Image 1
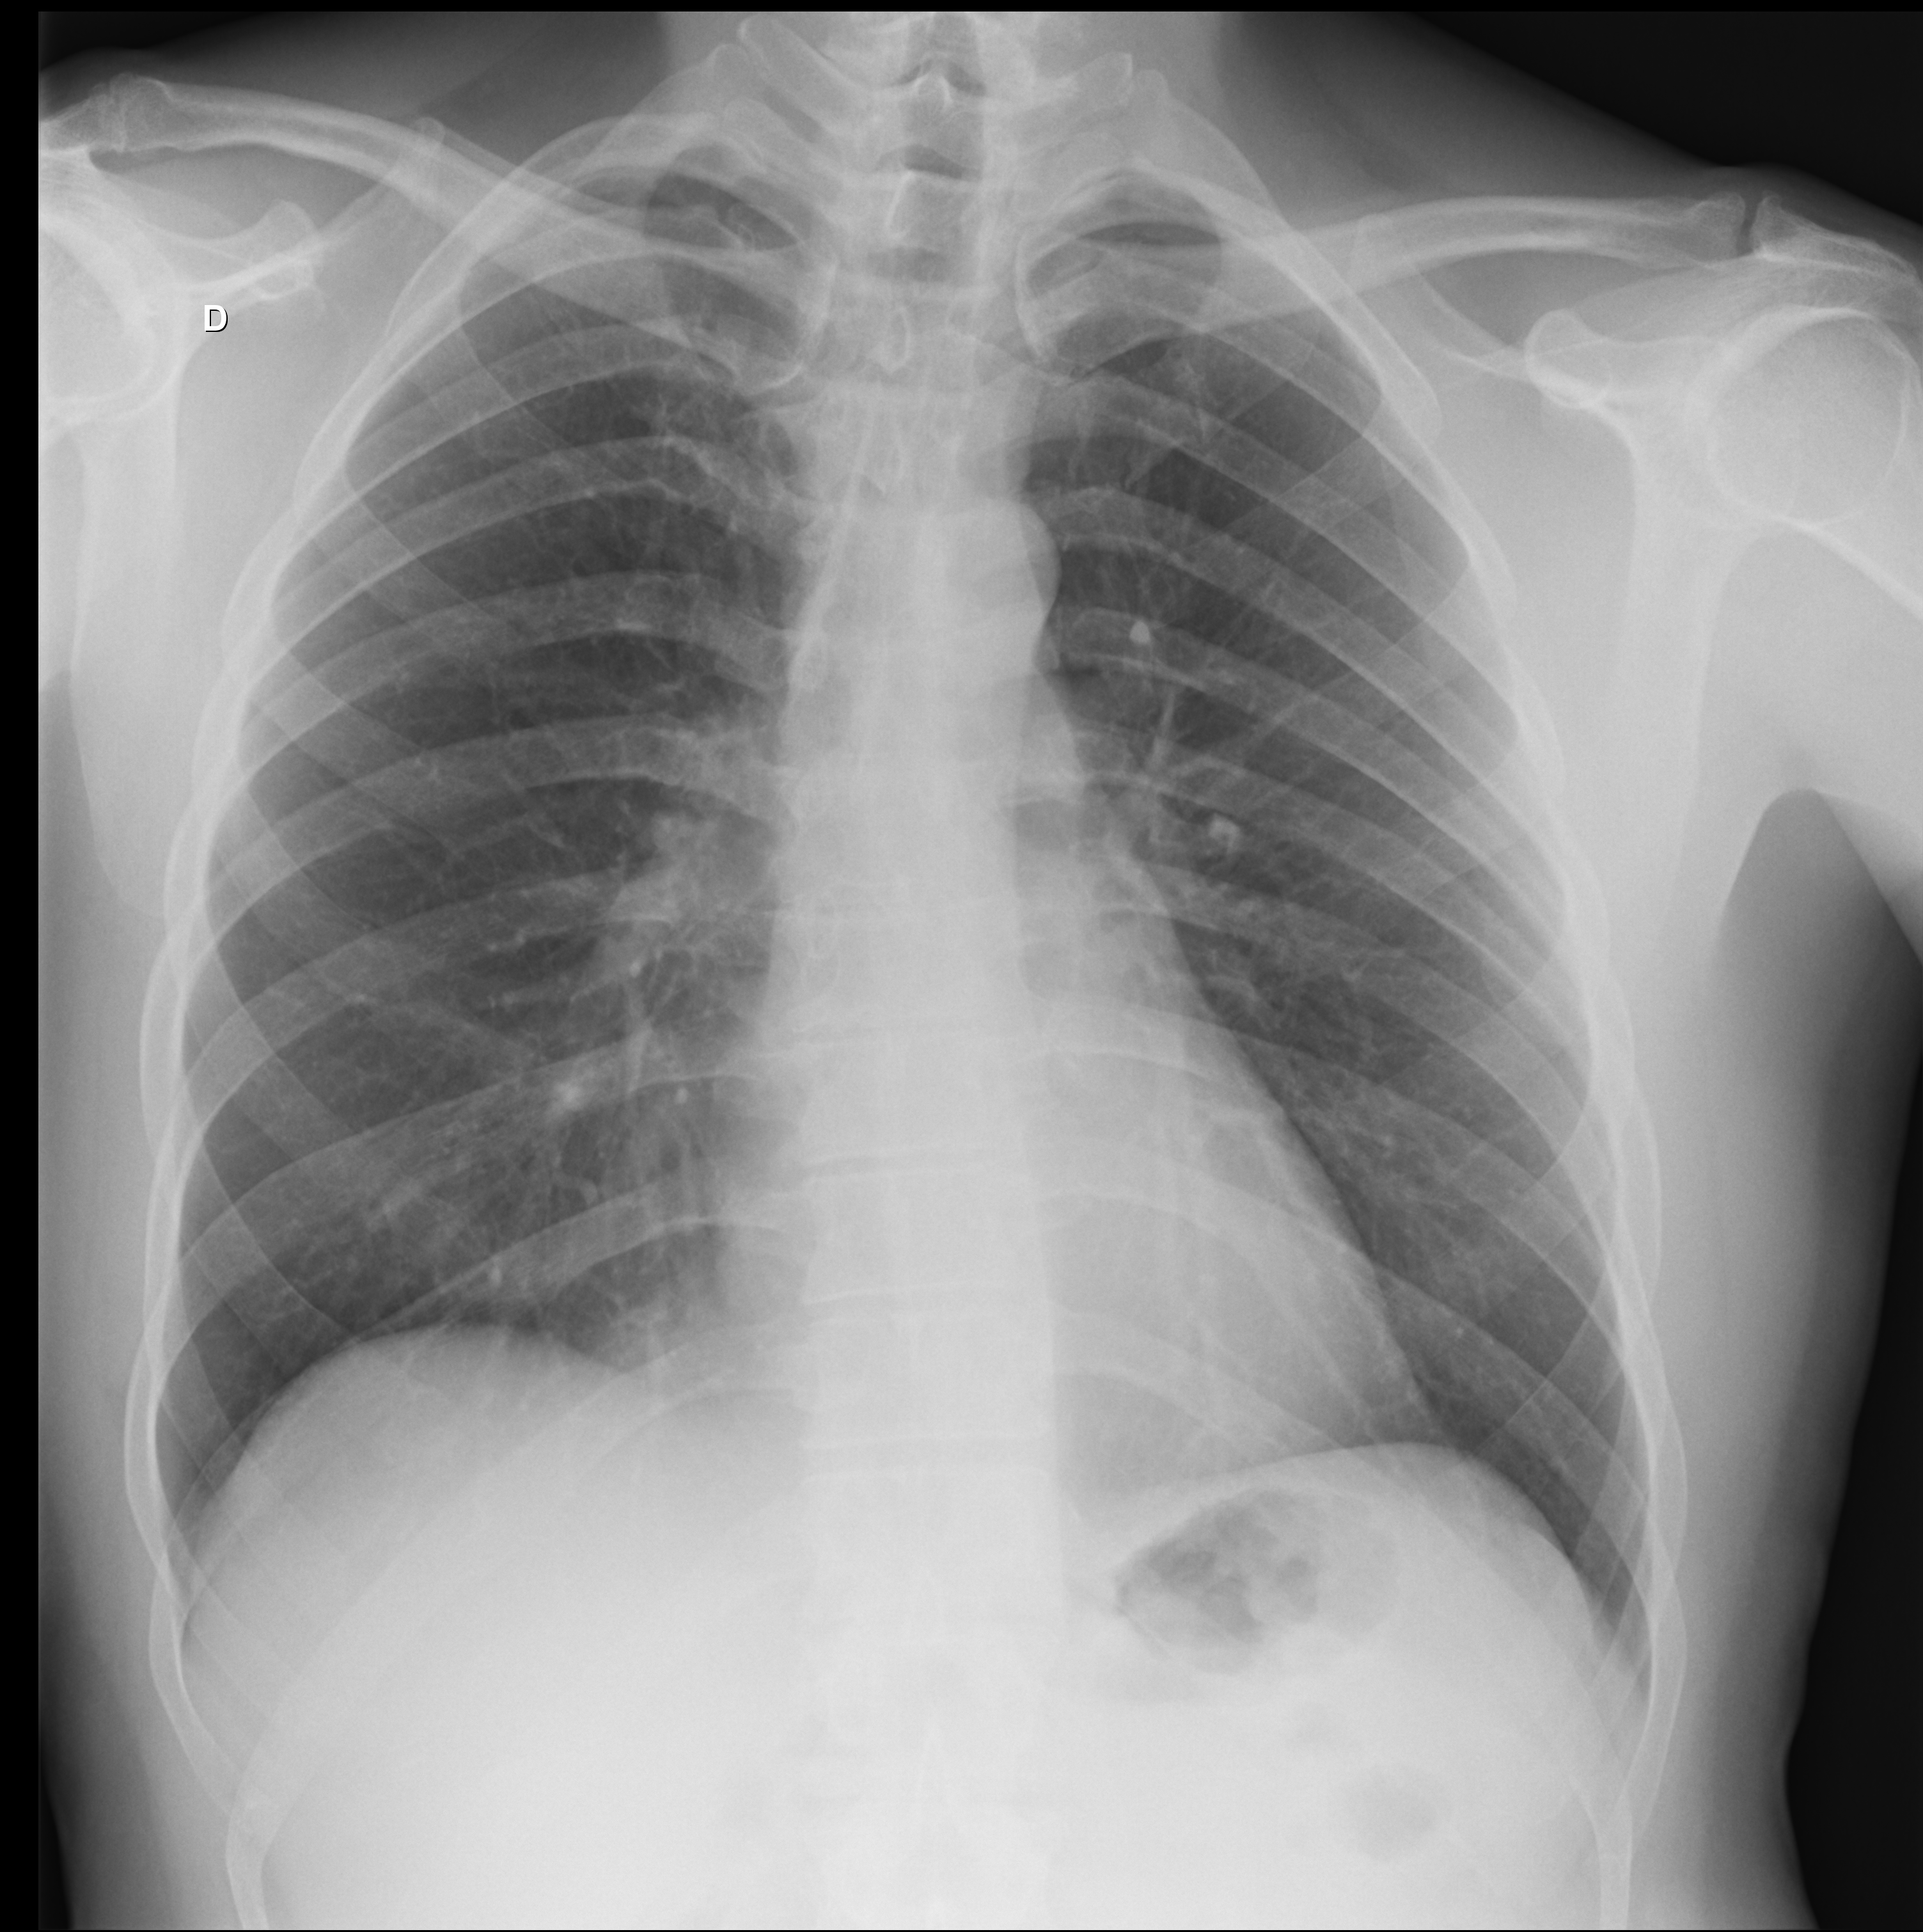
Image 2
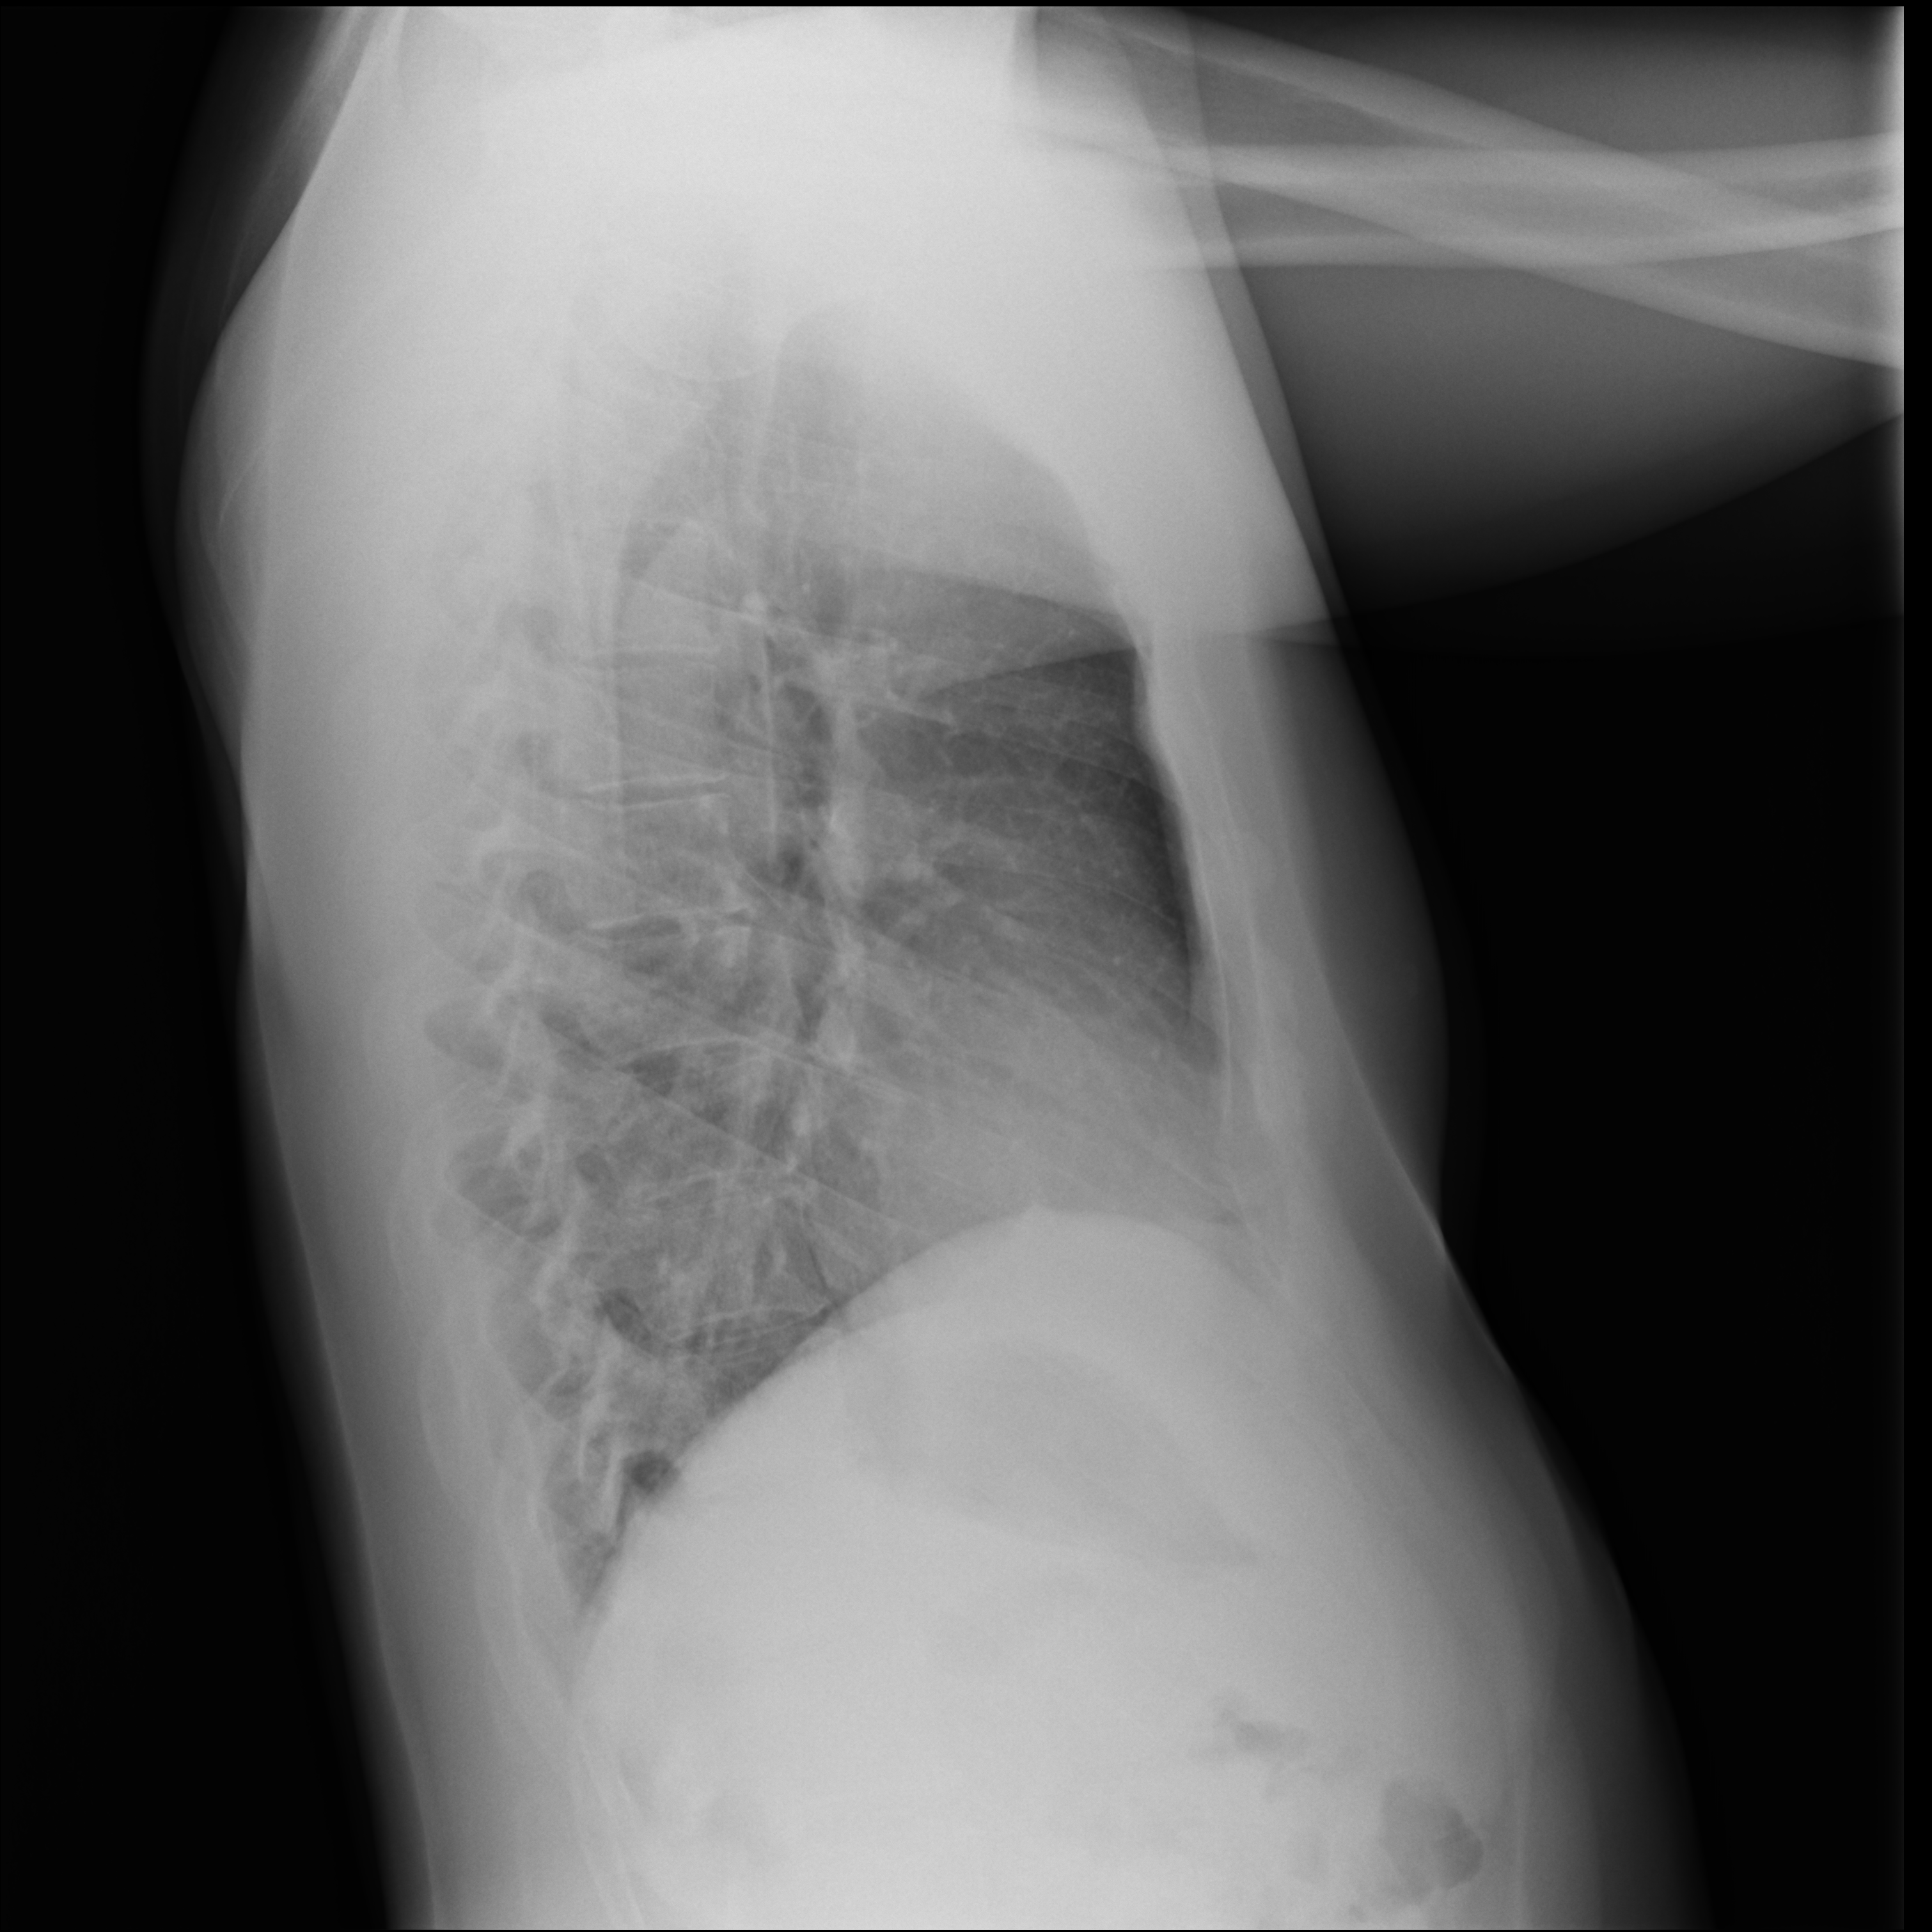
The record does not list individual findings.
Two chest films of the same patient: PA (Image 1), lateral (Image 2).
The patient tested negative for COVID-19 on a nasopharyngeal swab.
According to the record, there is no apparent lung pathology.